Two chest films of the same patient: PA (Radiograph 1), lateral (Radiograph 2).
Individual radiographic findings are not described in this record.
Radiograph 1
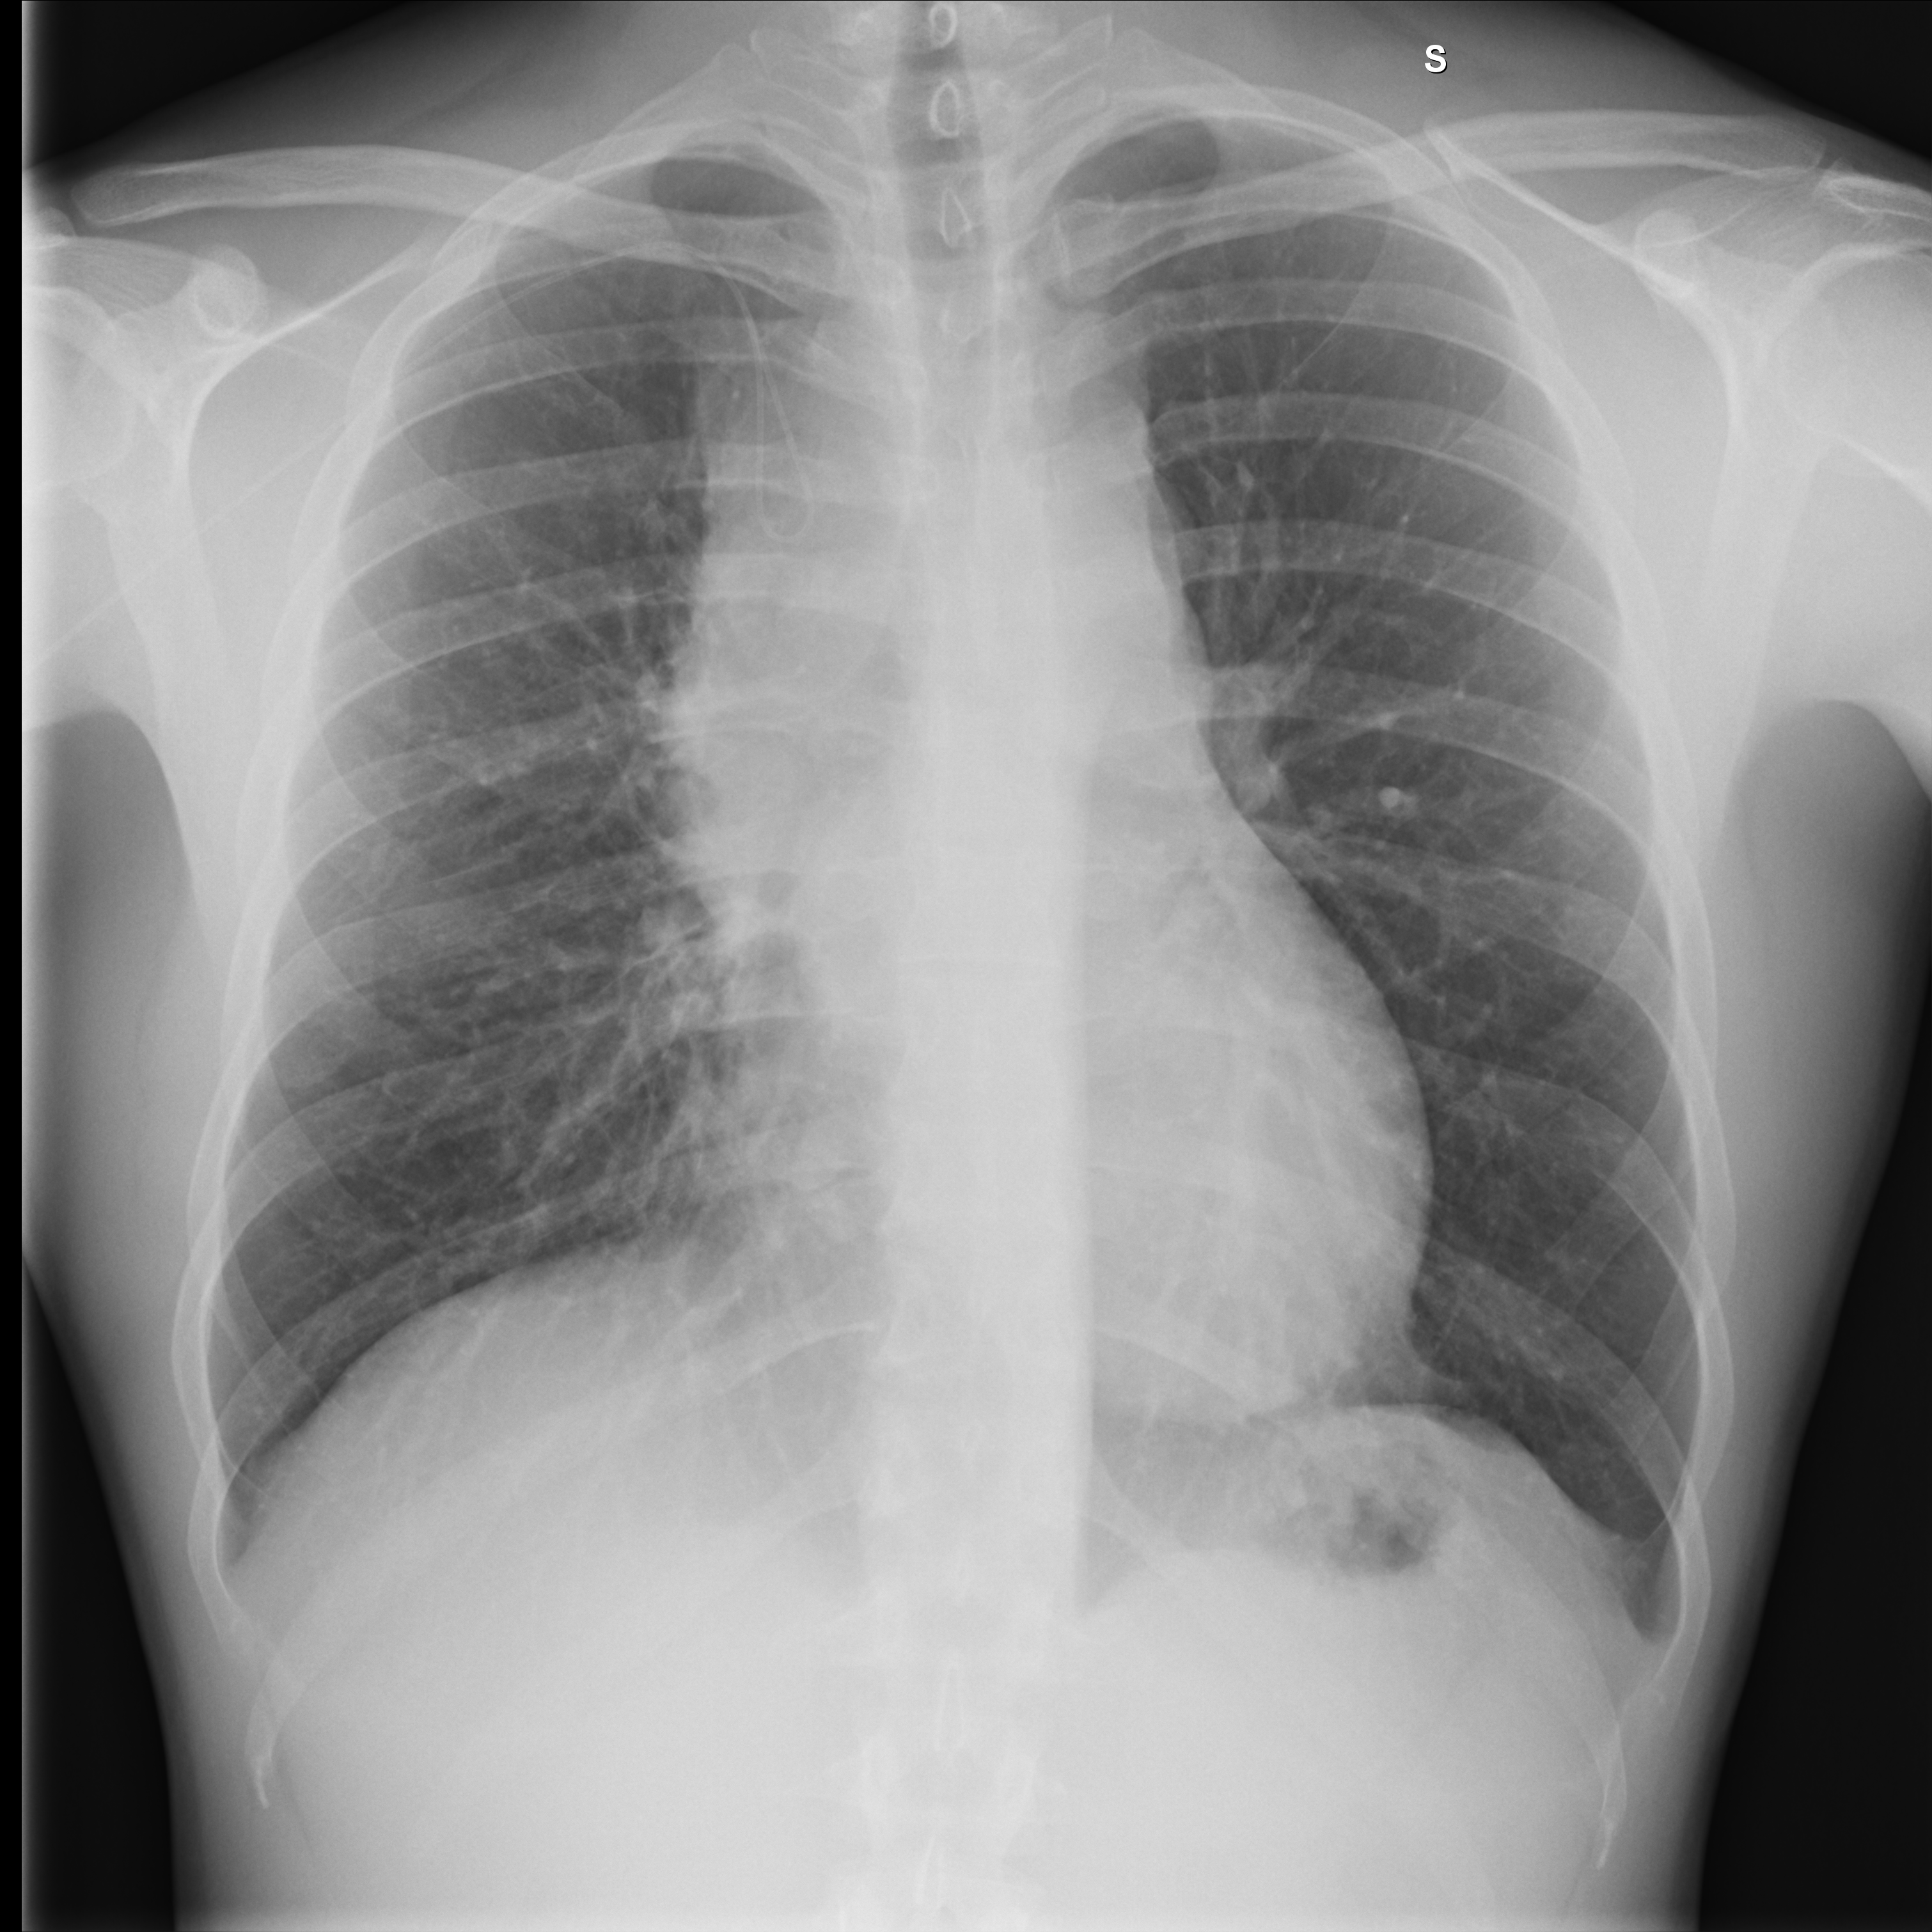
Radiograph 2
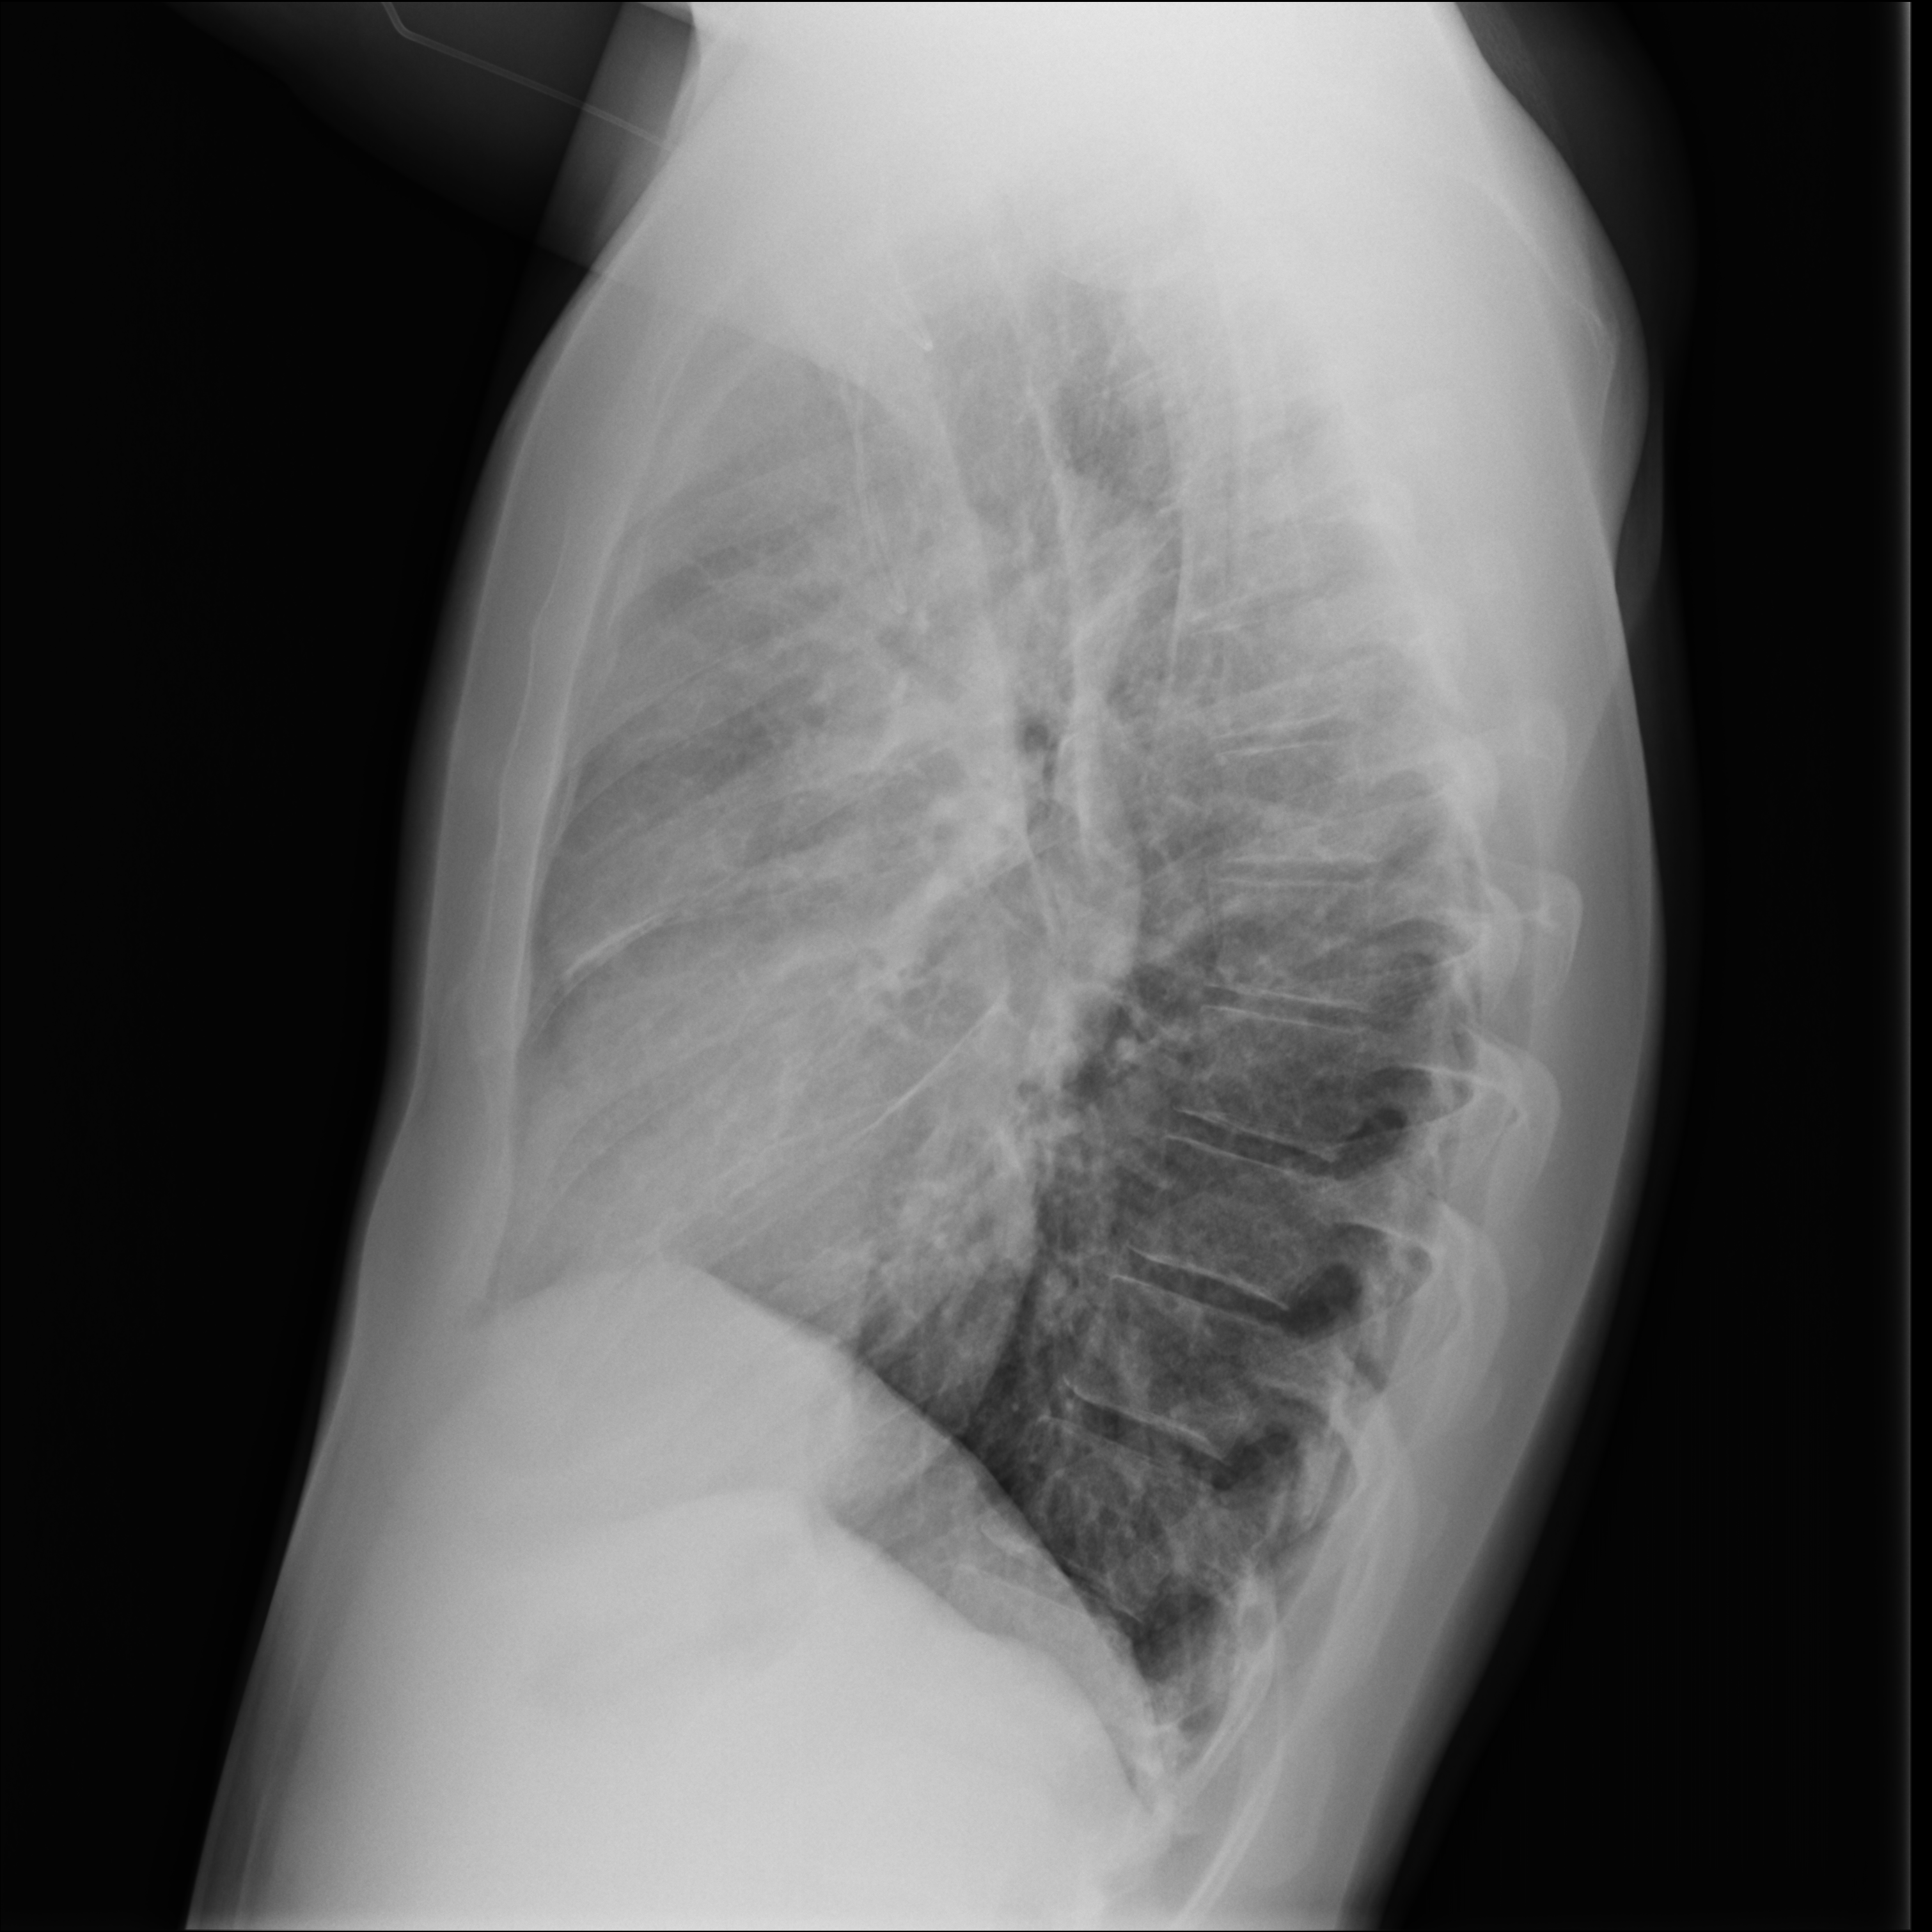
{
  "covid19_swab": "negative (virus not detected)",
  "recorded_assessment": "radiological finding recorded"
}